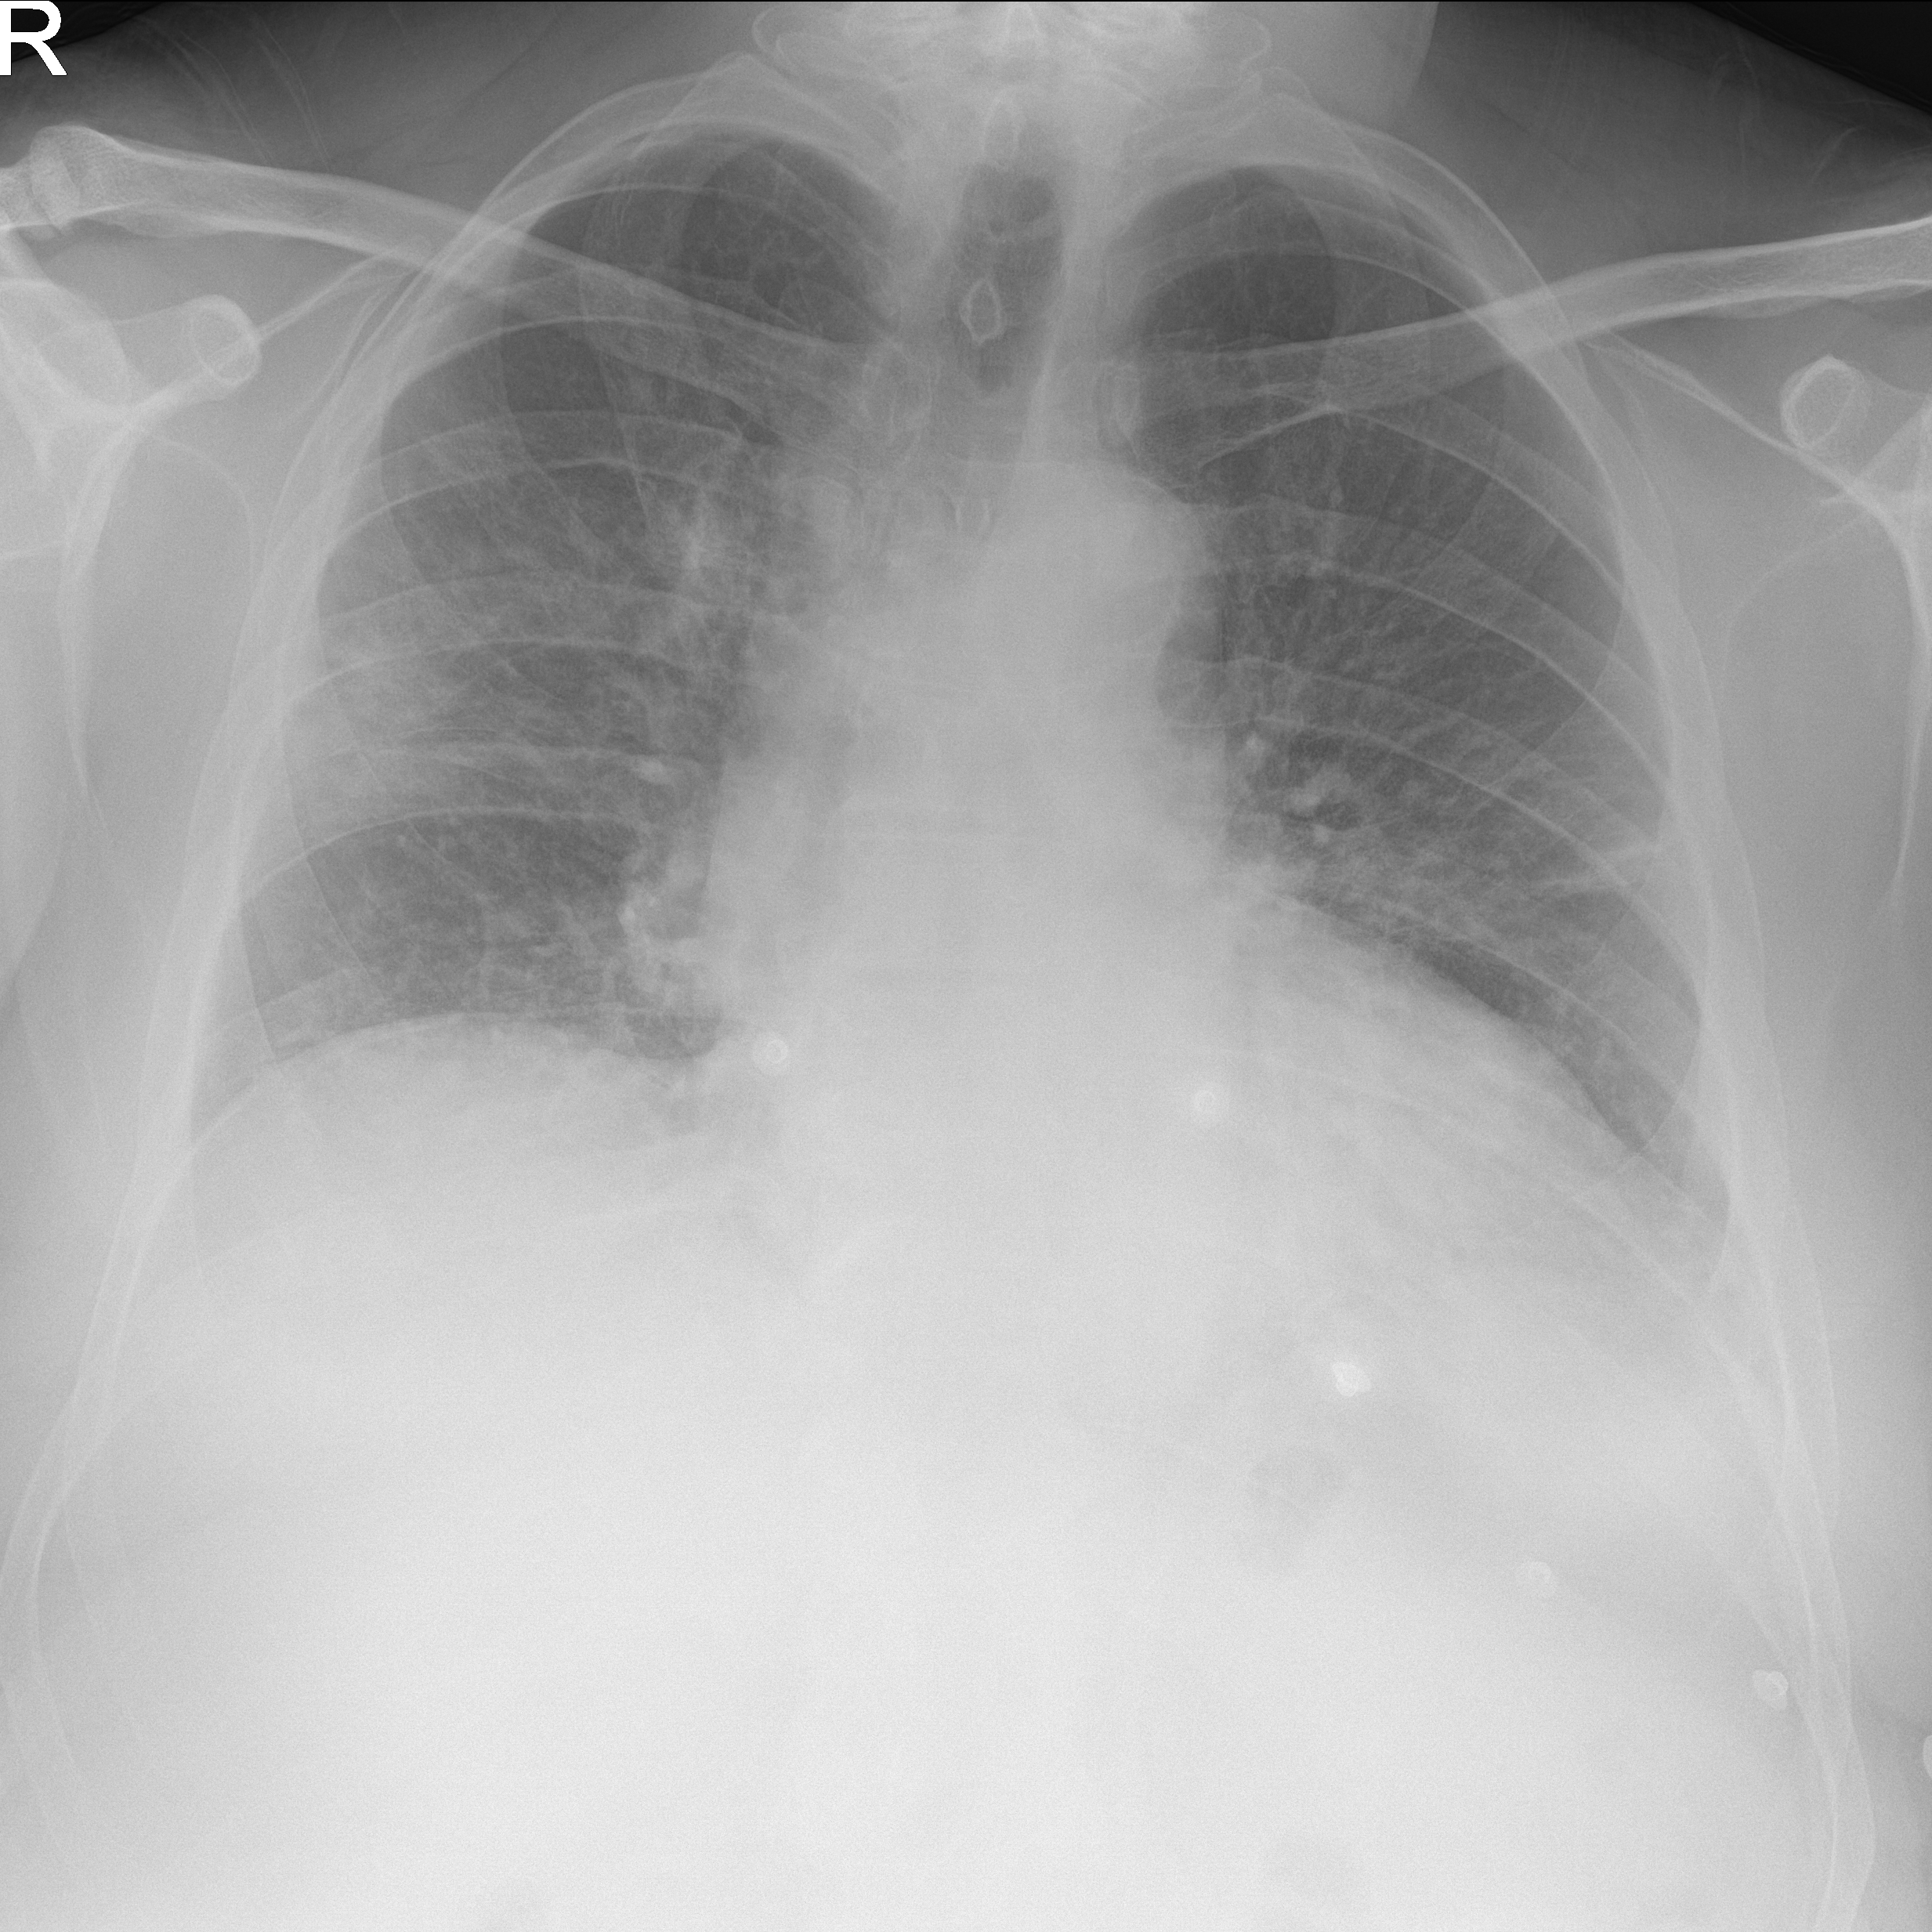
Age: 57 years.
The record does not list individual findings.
Examination: chest radiograph
Sex: male
COVID-19 swab: positive